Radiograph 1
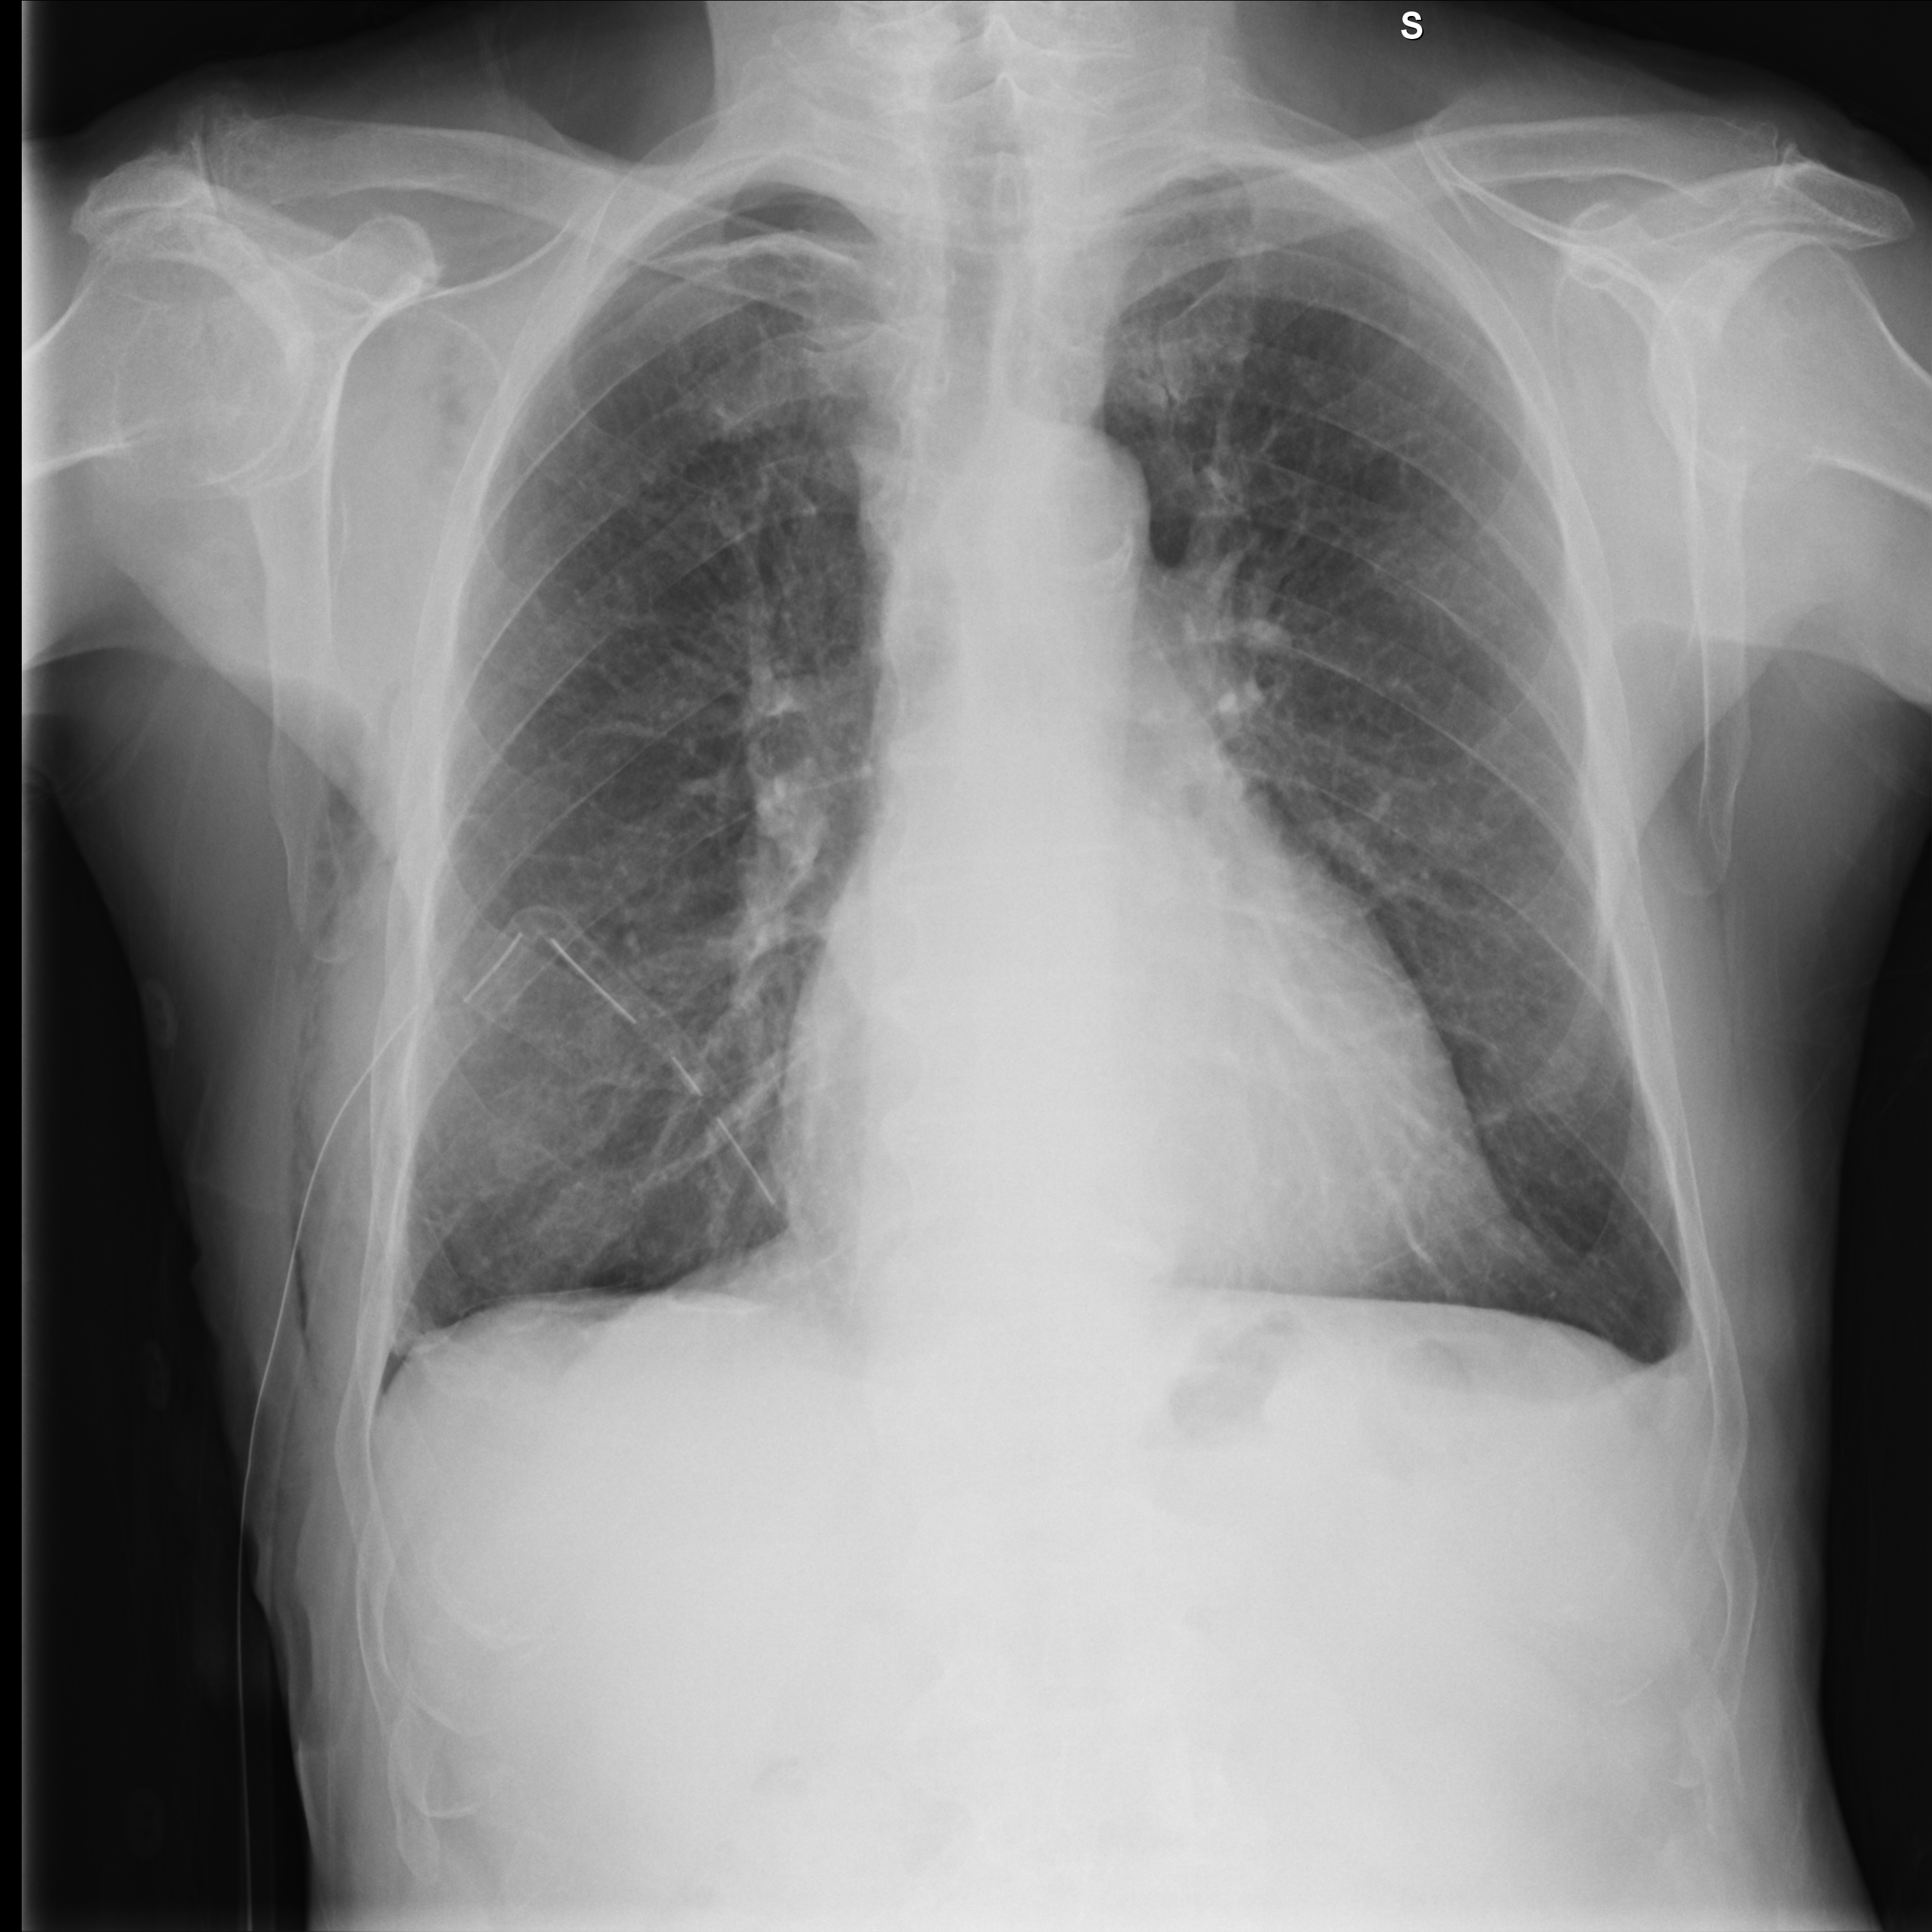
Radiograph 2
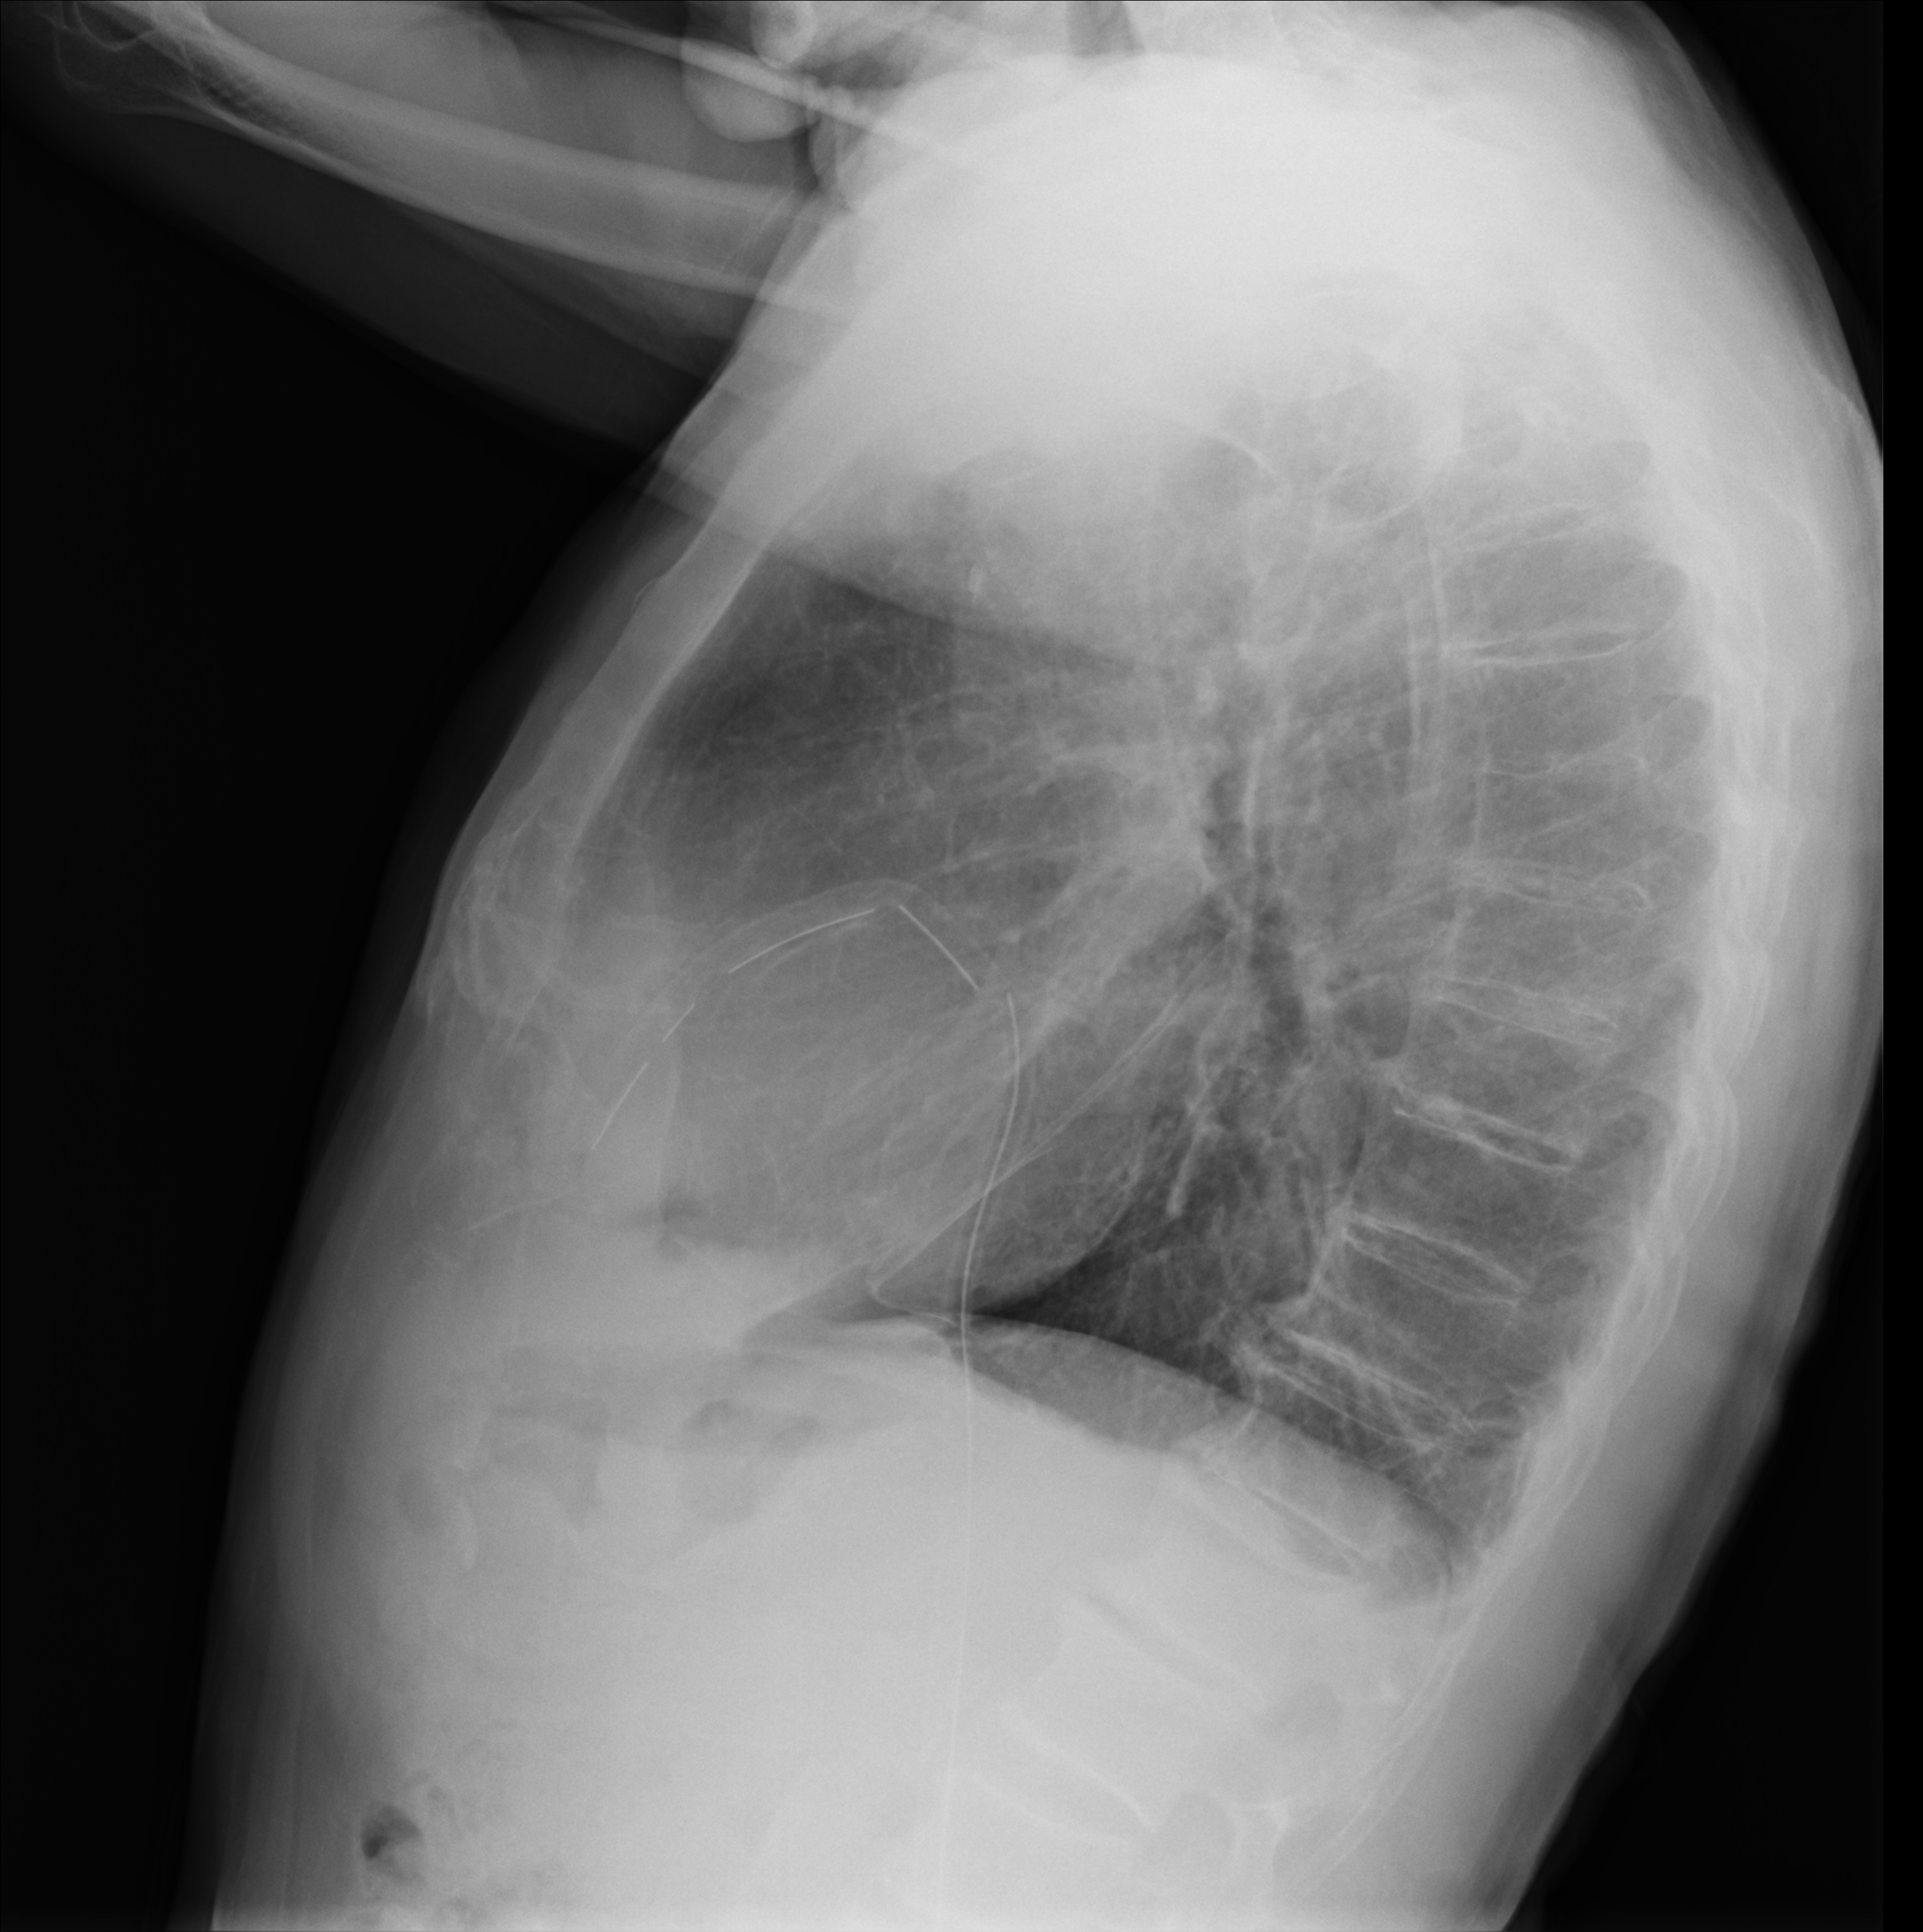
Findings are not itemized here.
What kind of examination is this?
Examination: chest radiography. Views: PA (Radiograph 1), lateral (Radiograph 2).
The patient's COVID-19 swab test came back negative.
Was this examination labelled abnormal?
Yes. An abnormal finding was recorded.